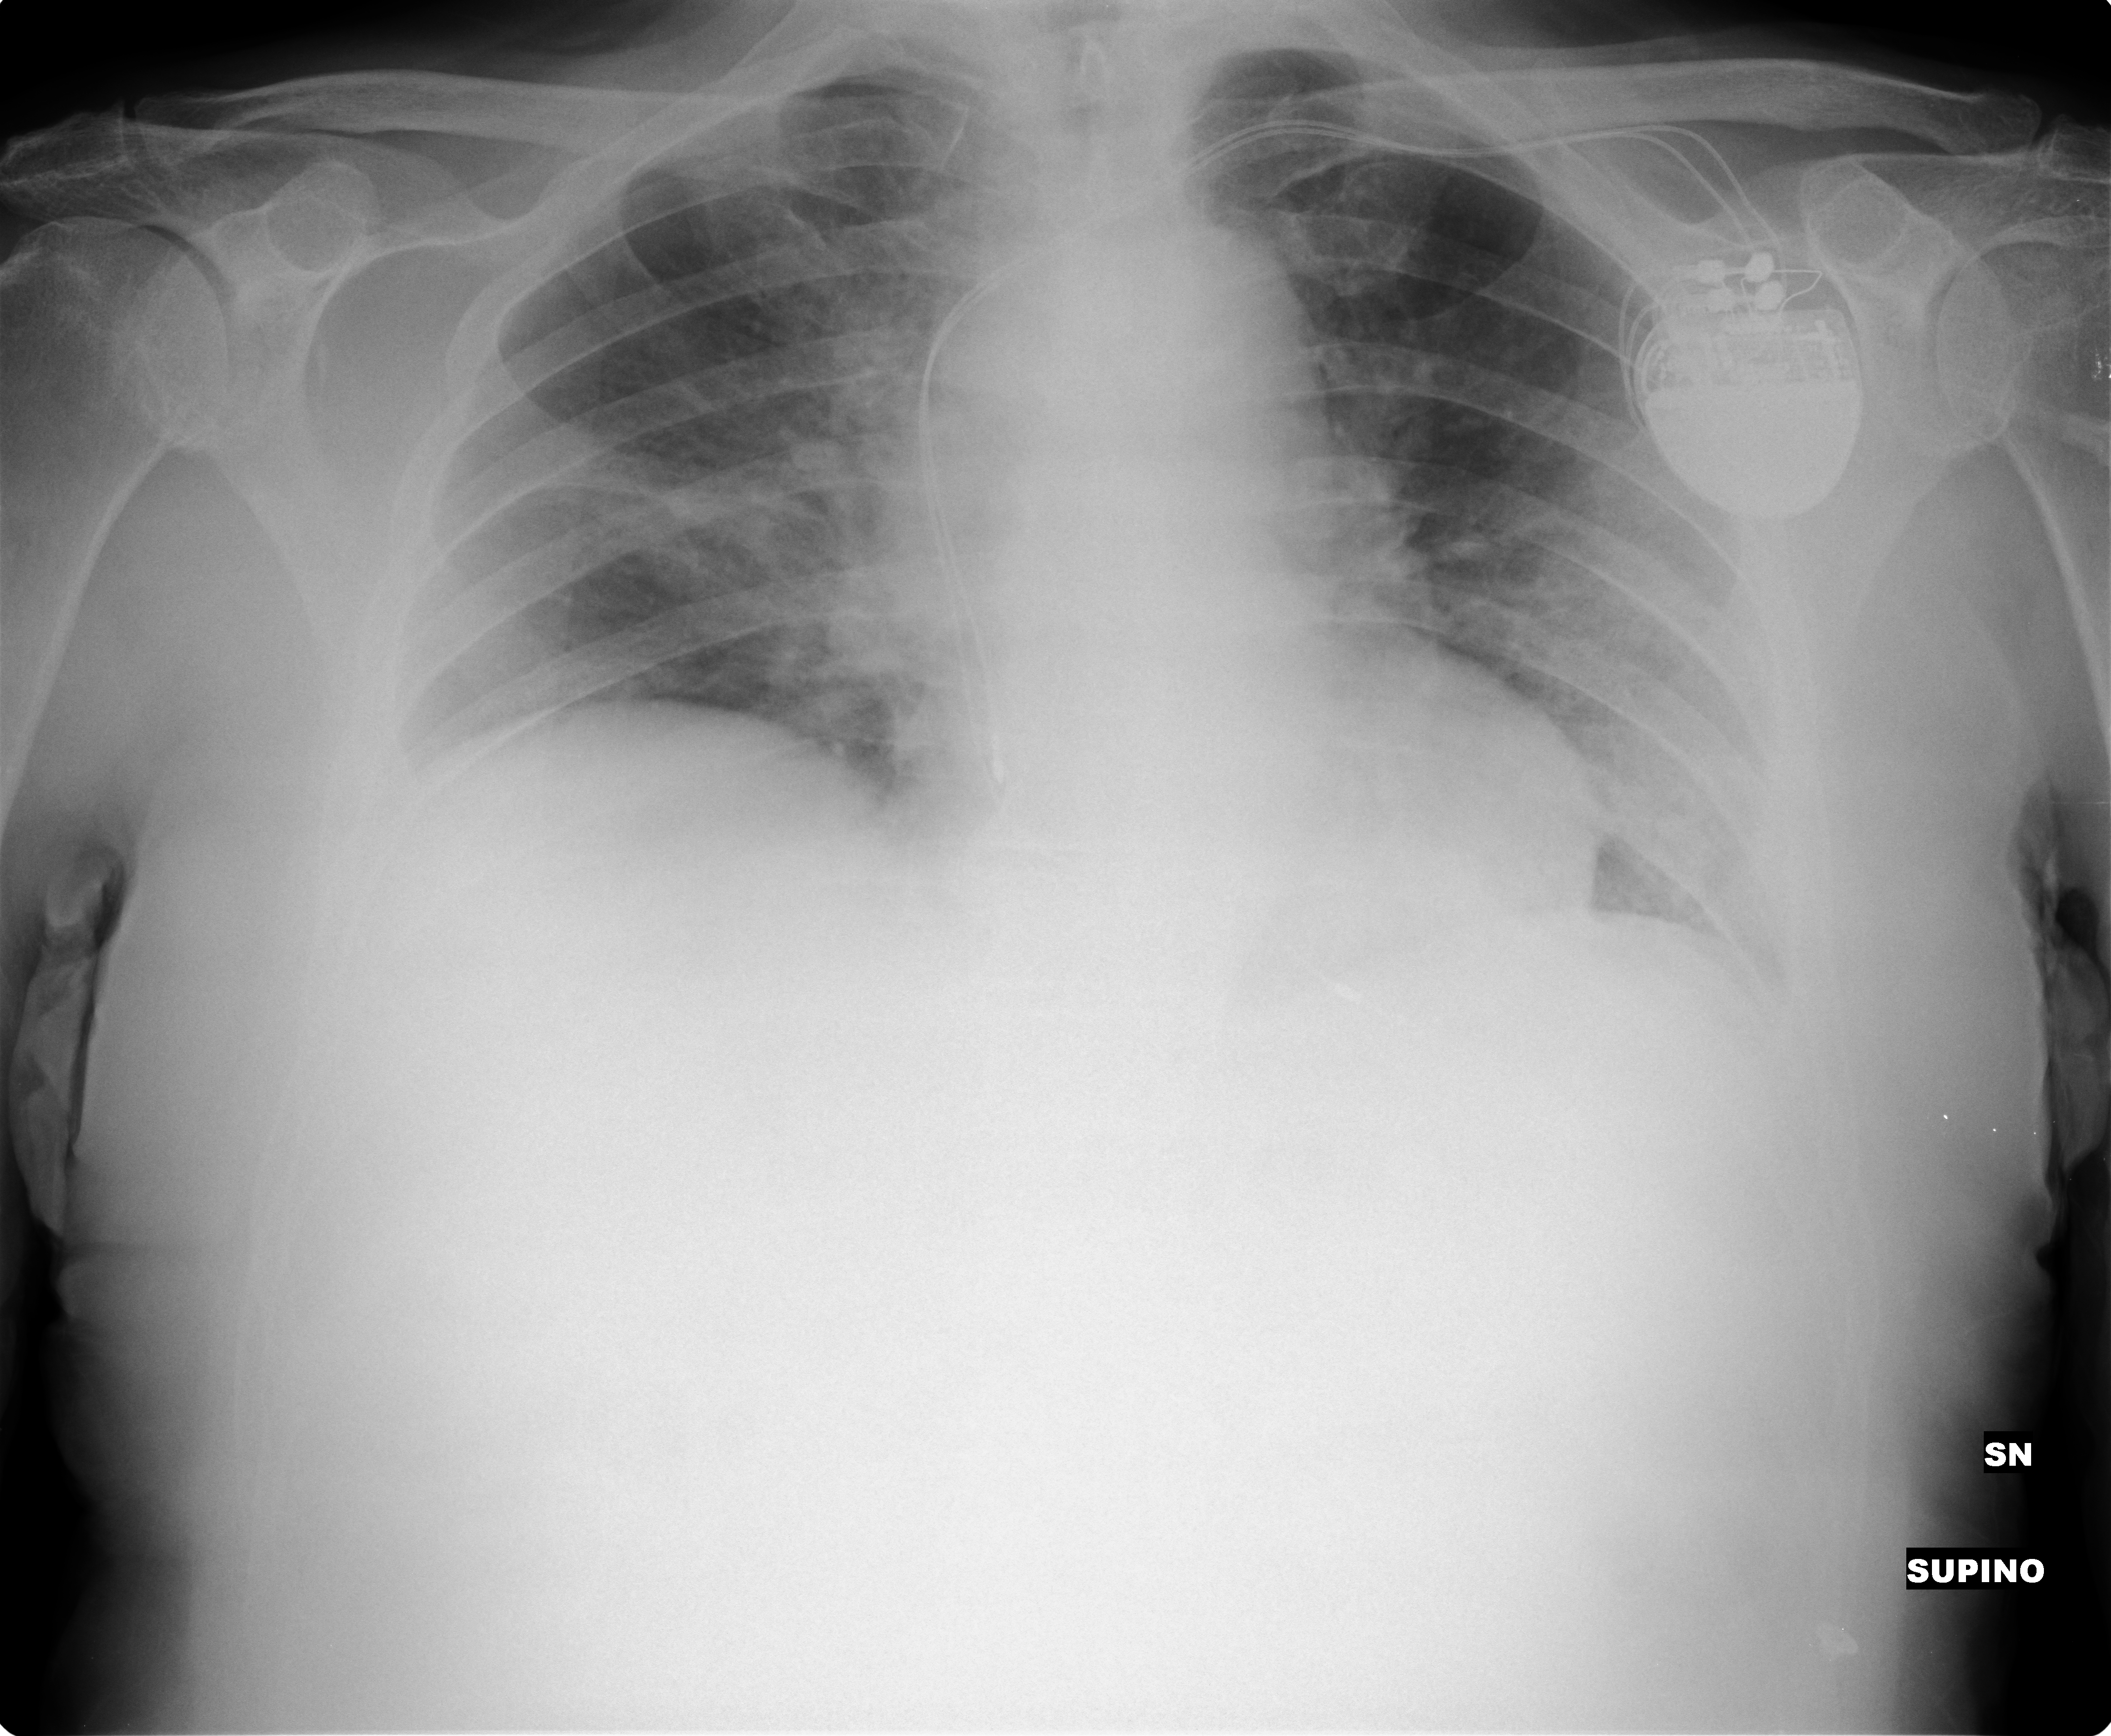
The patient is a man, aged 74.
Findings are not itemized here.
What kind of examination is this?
This is a radiograph of the chest.
The patient's COVID-19 swab test came back positive.
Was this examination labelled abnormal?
Yes. On radiologist review, at least one radiological finding was present.